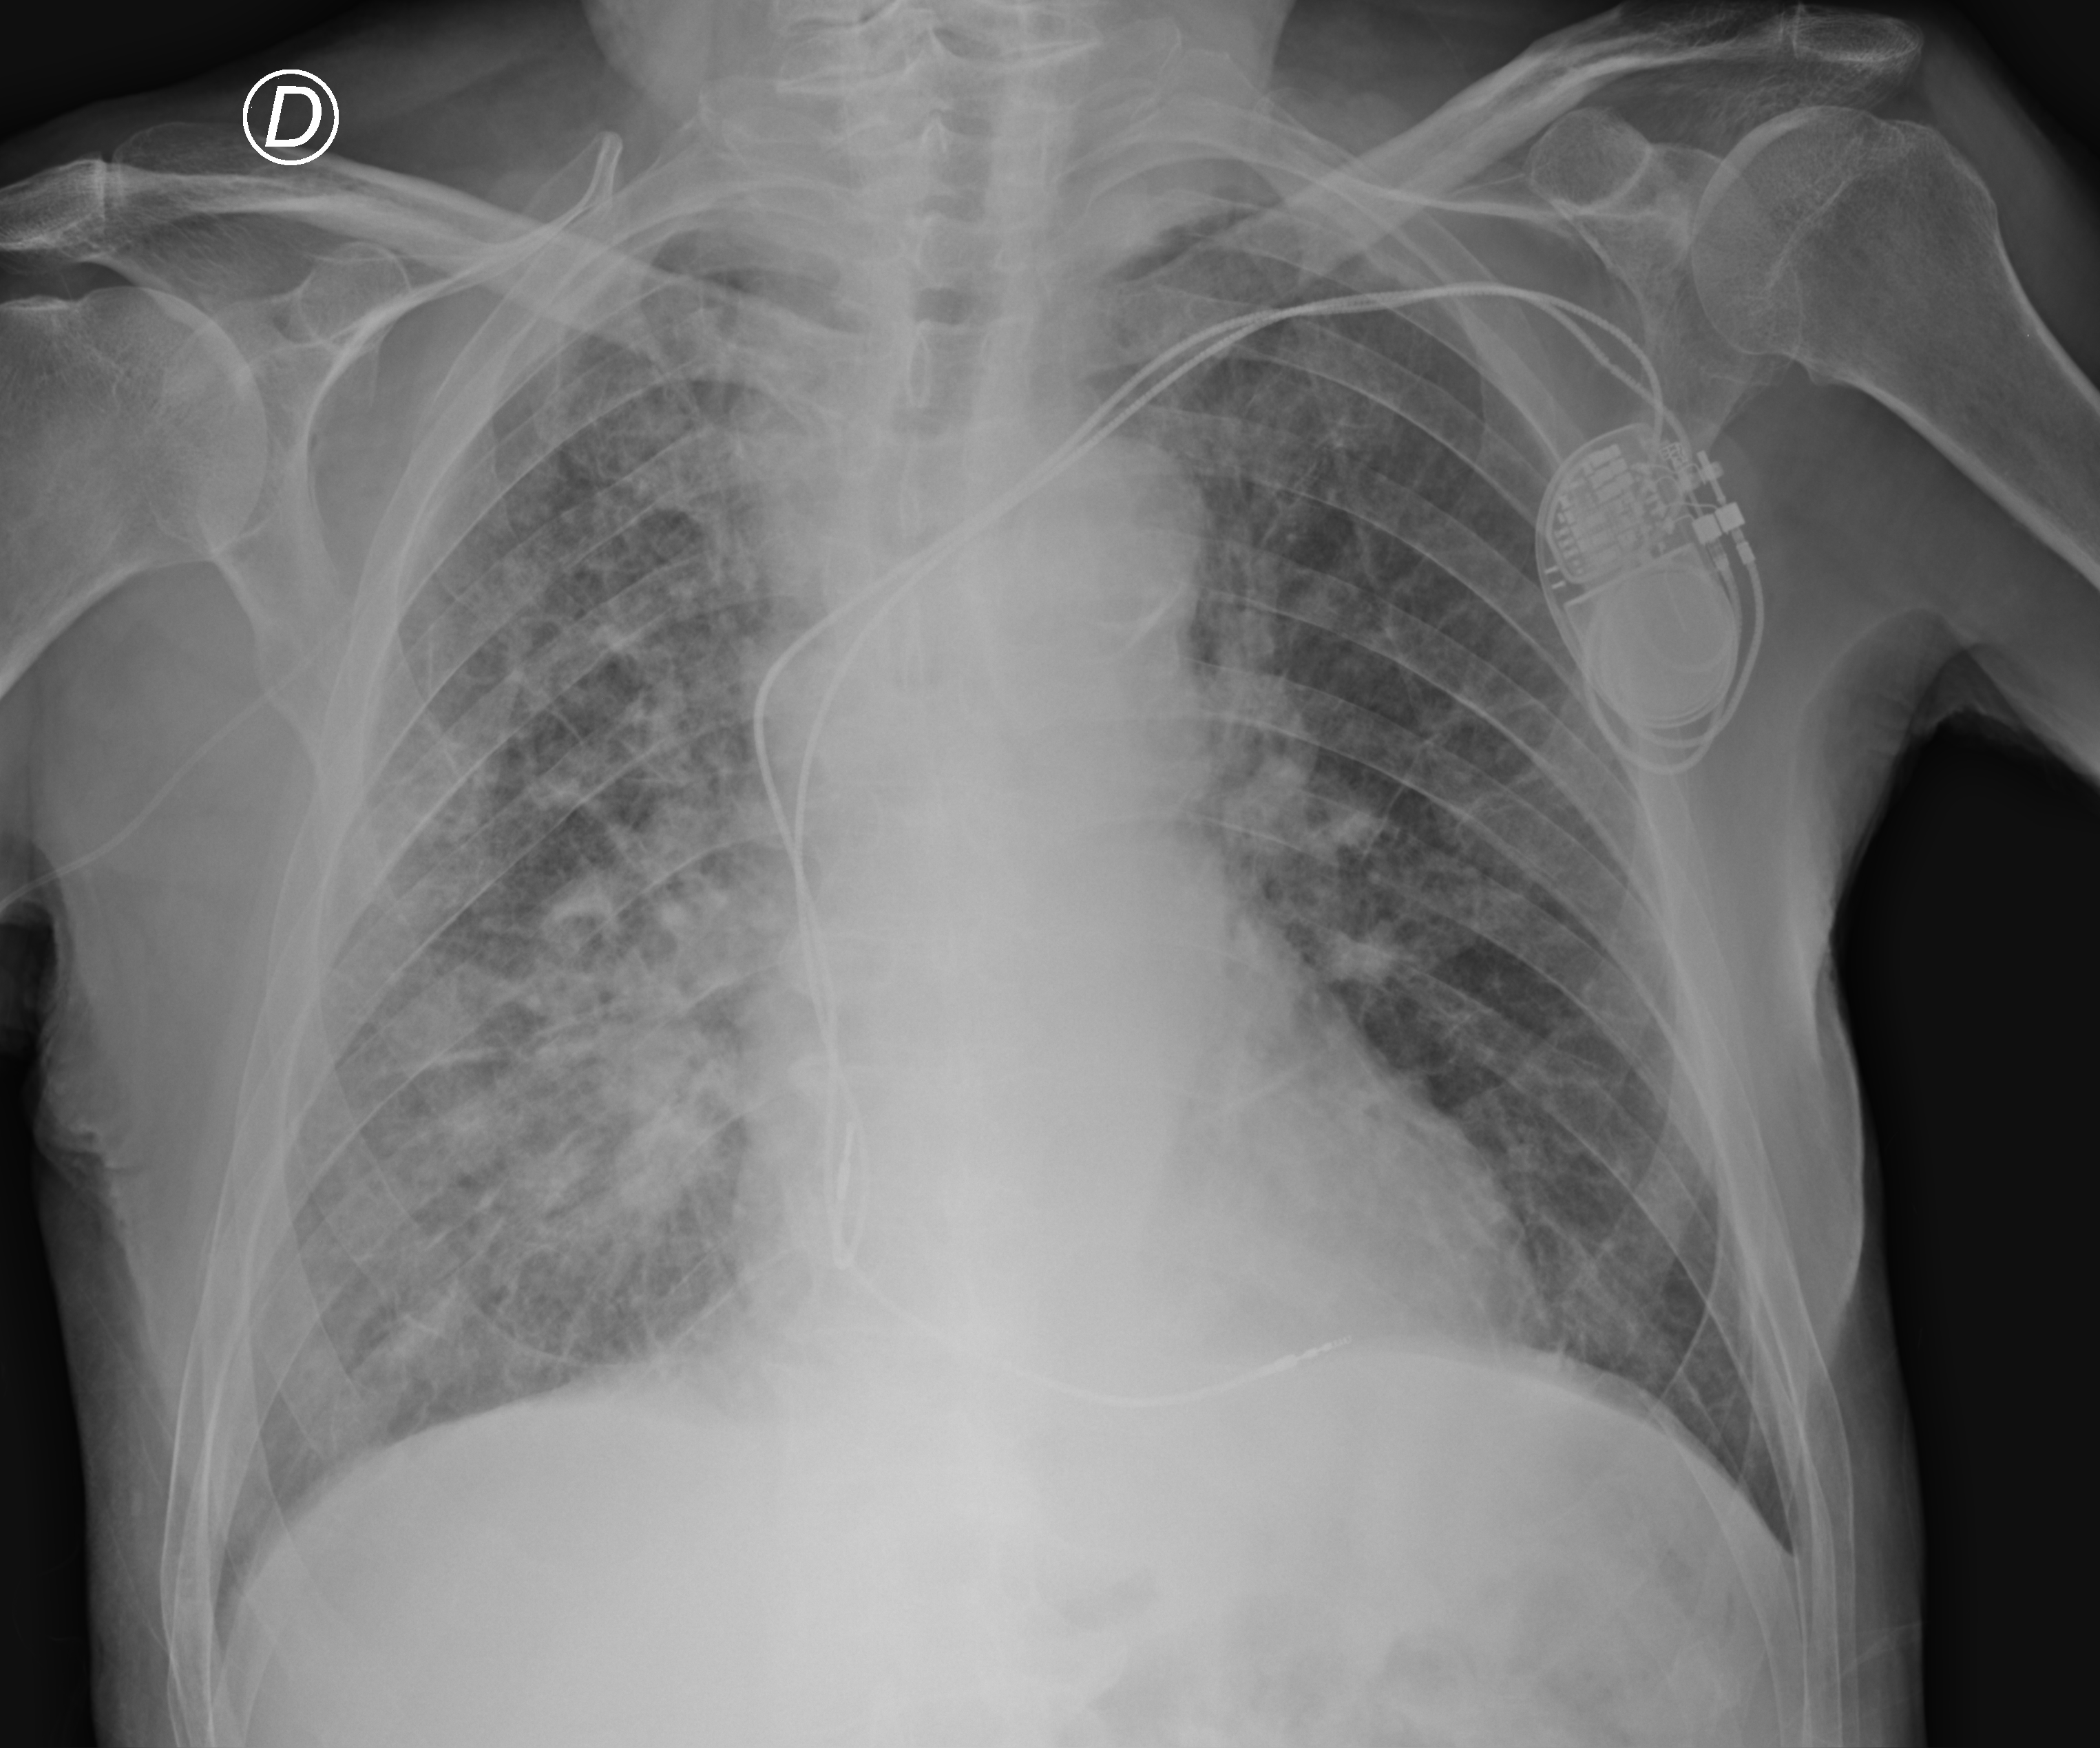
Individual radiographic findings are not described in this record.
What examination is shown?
Chest X-ray, anteroposterior (AP) projection.
Laboratory testing of a nasopharyngeal swab was positive for SARS-CoV-2.